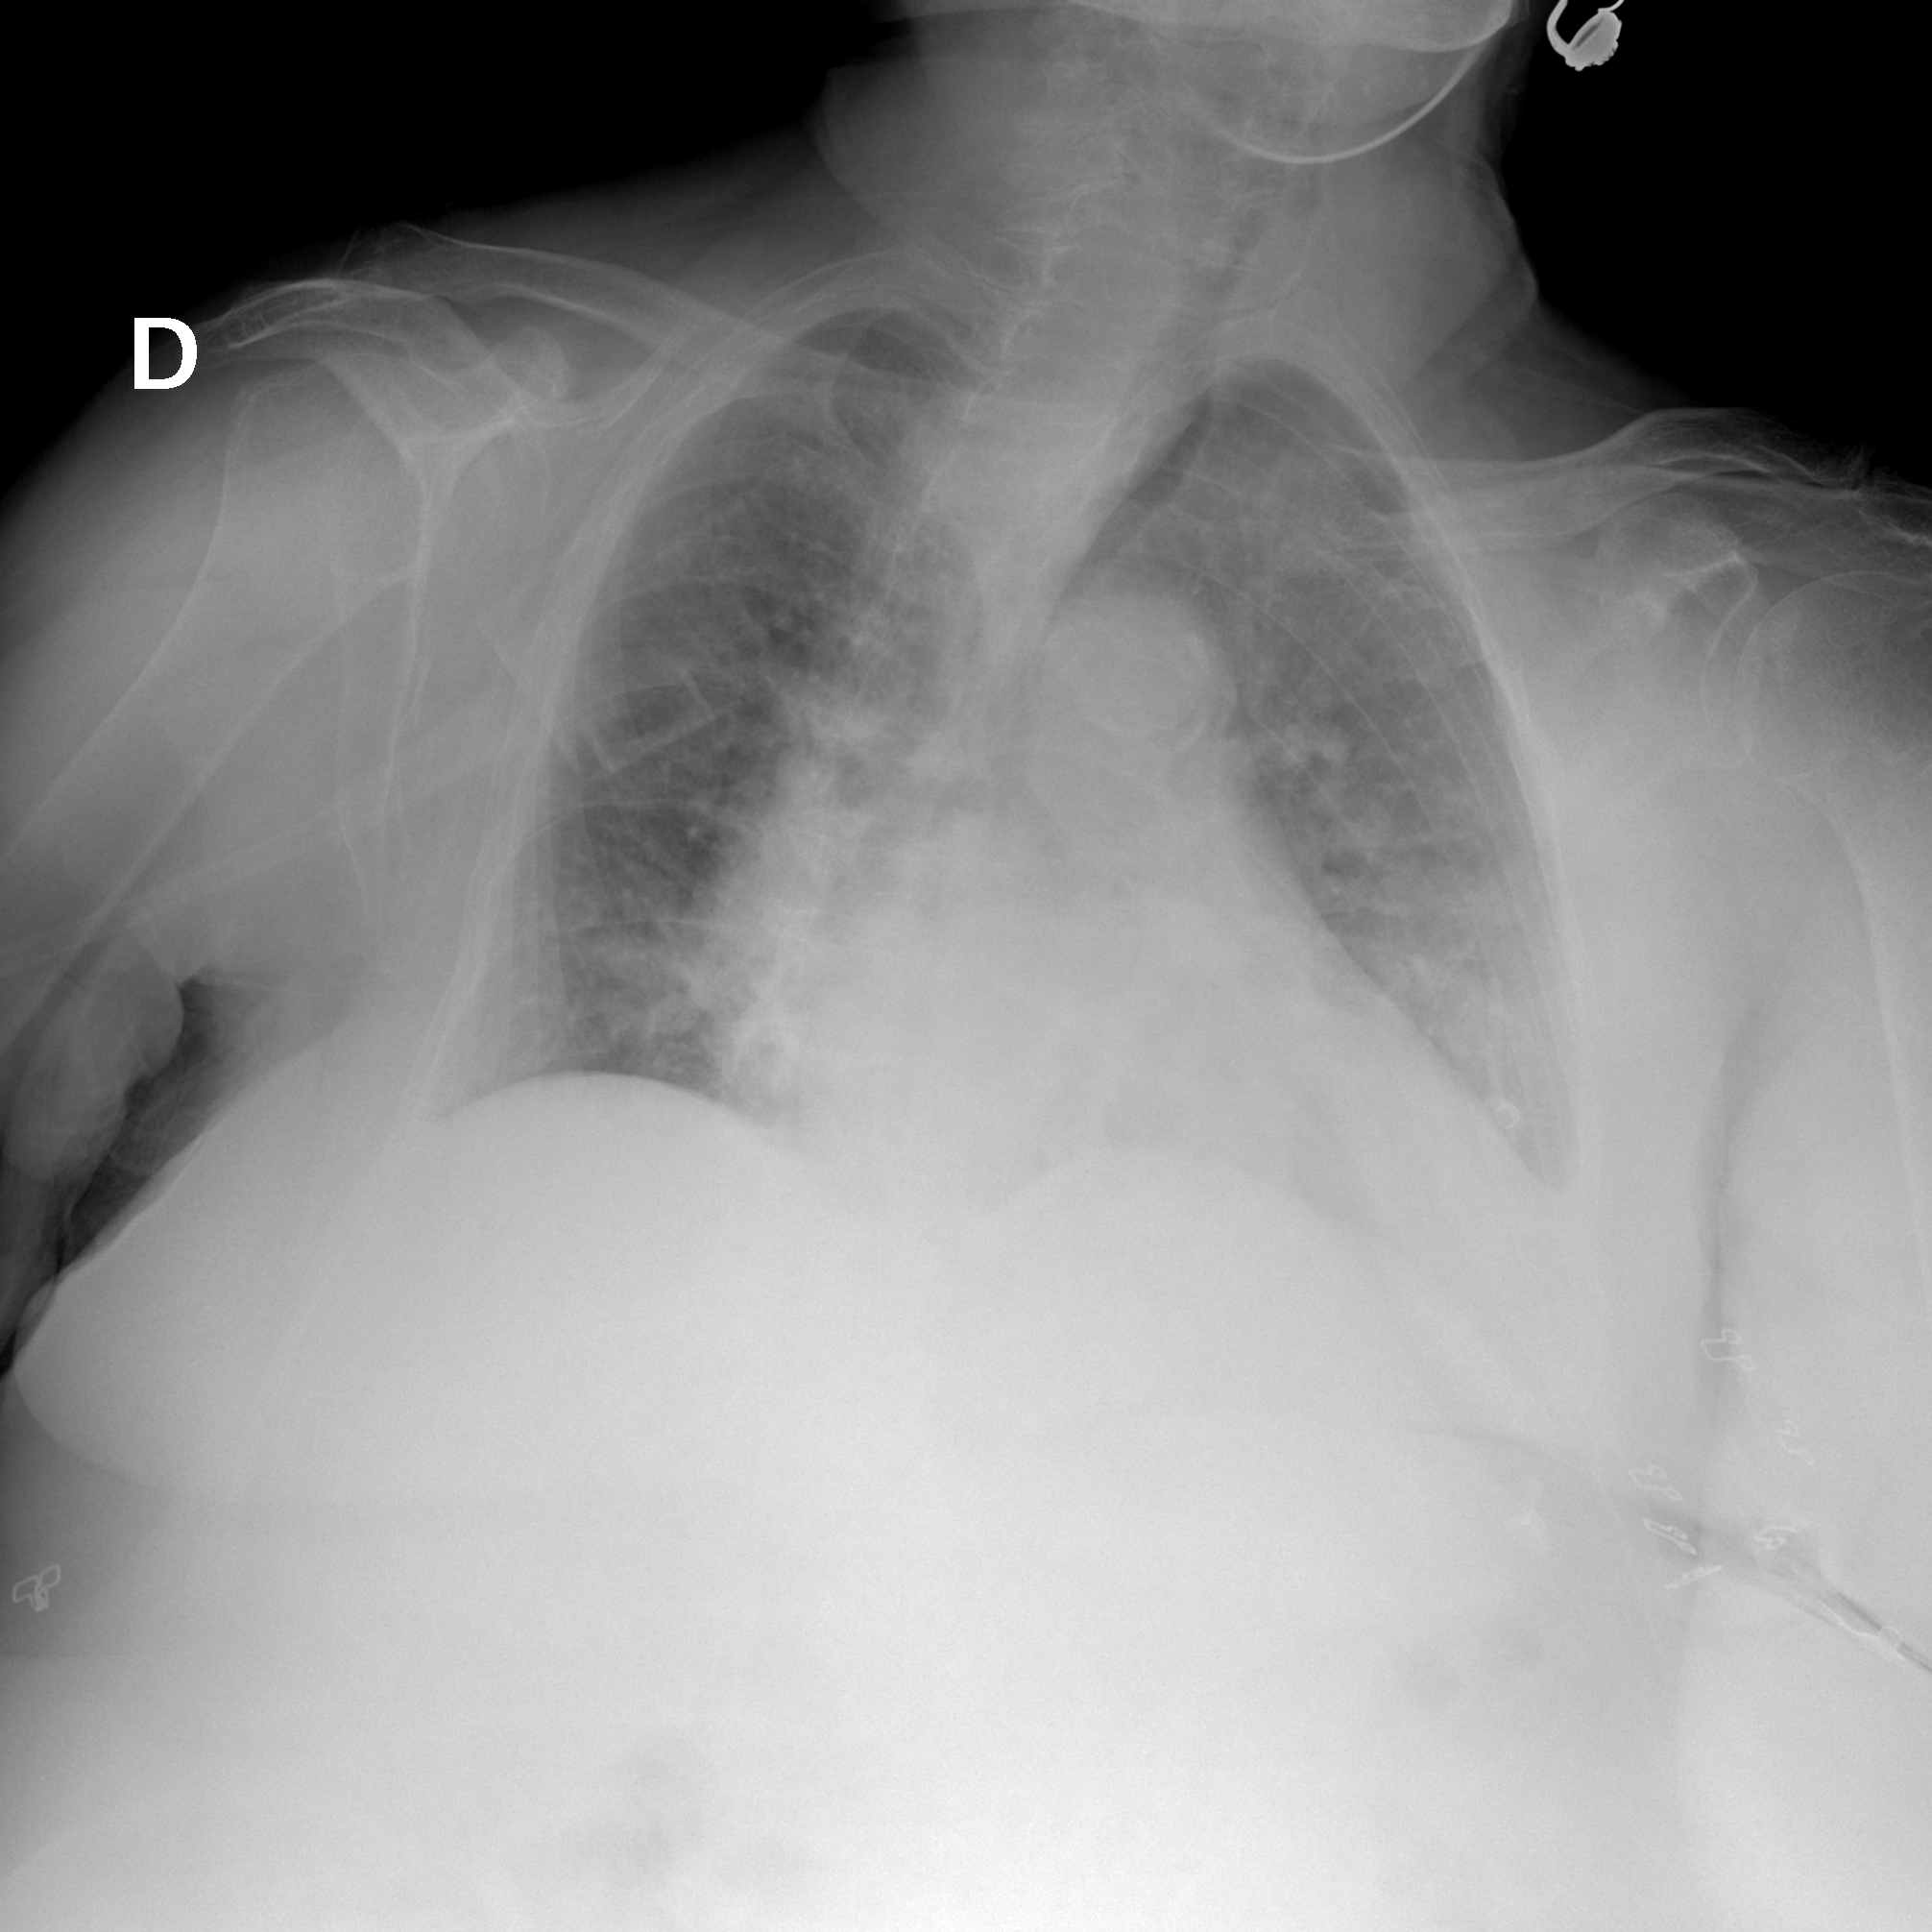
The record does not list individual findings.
Examination: chest radiograph
Projection: AP
COVID-19 swab: positive (virus detected)